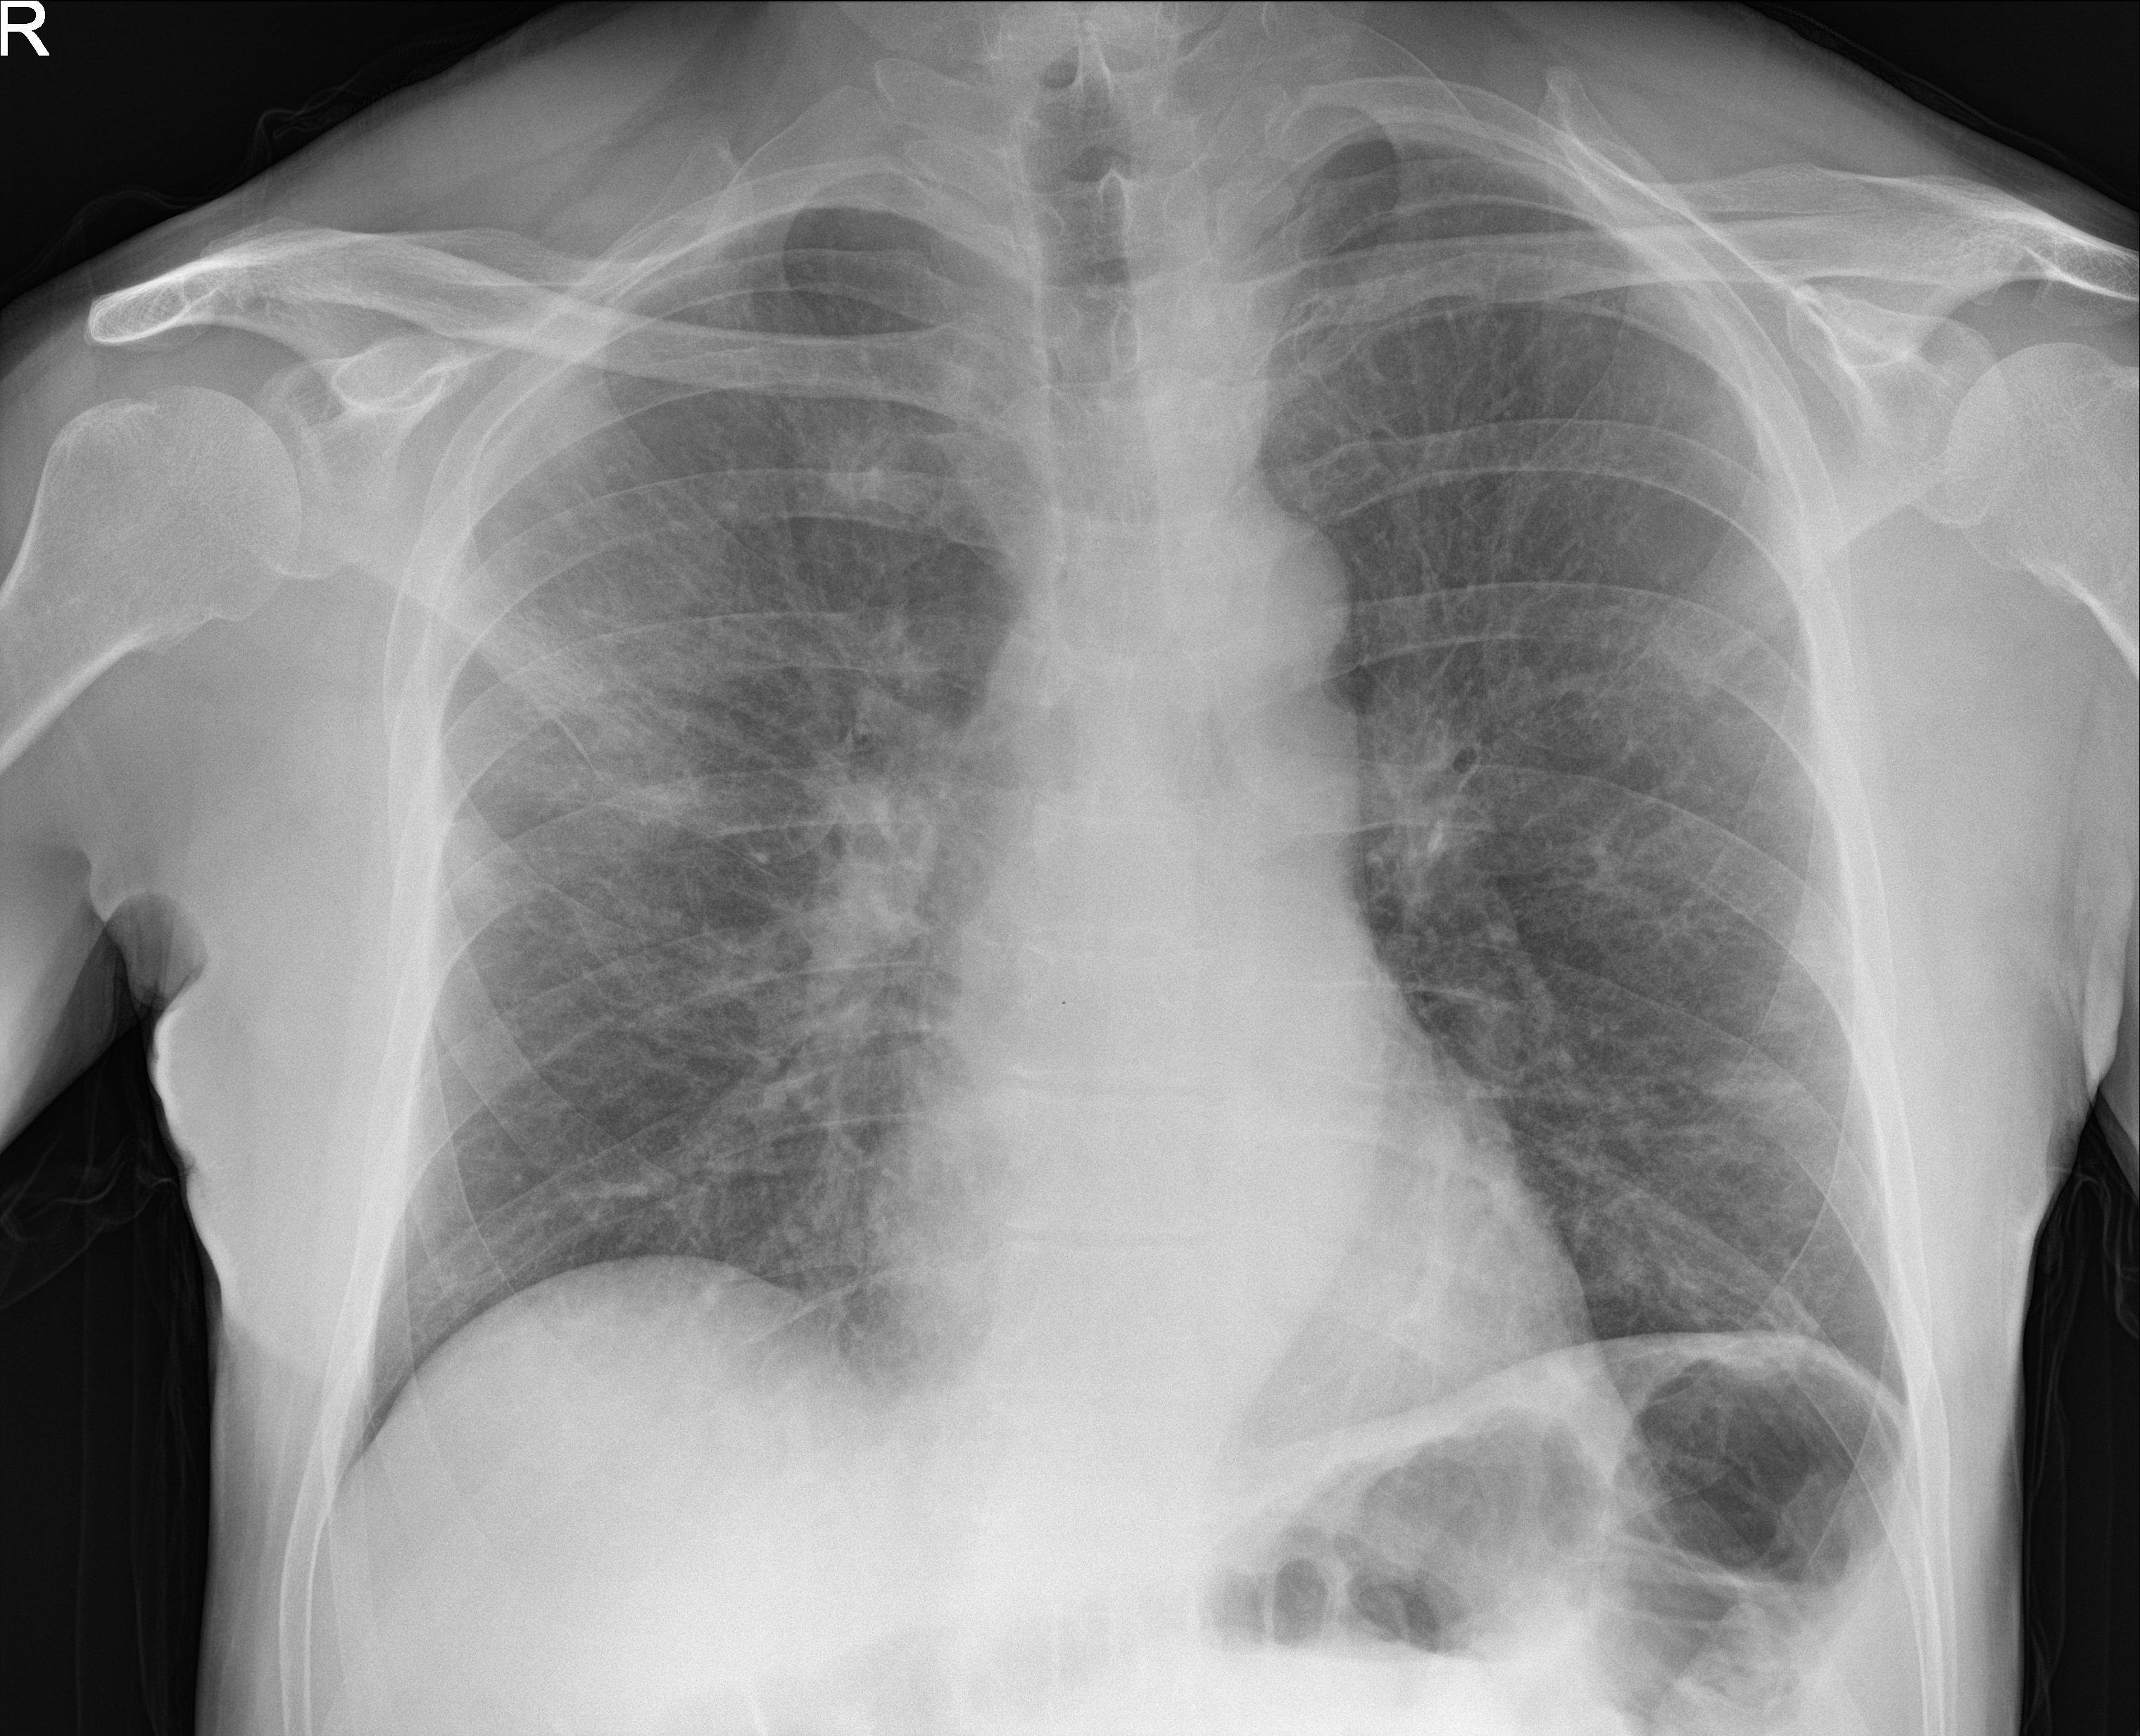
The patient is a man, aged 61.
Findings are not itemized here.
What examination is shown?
This is a chest radiograph in the PA (posteroanterior) projection.
The nasopharyngeal swab was positive for SARS-CoV-2.